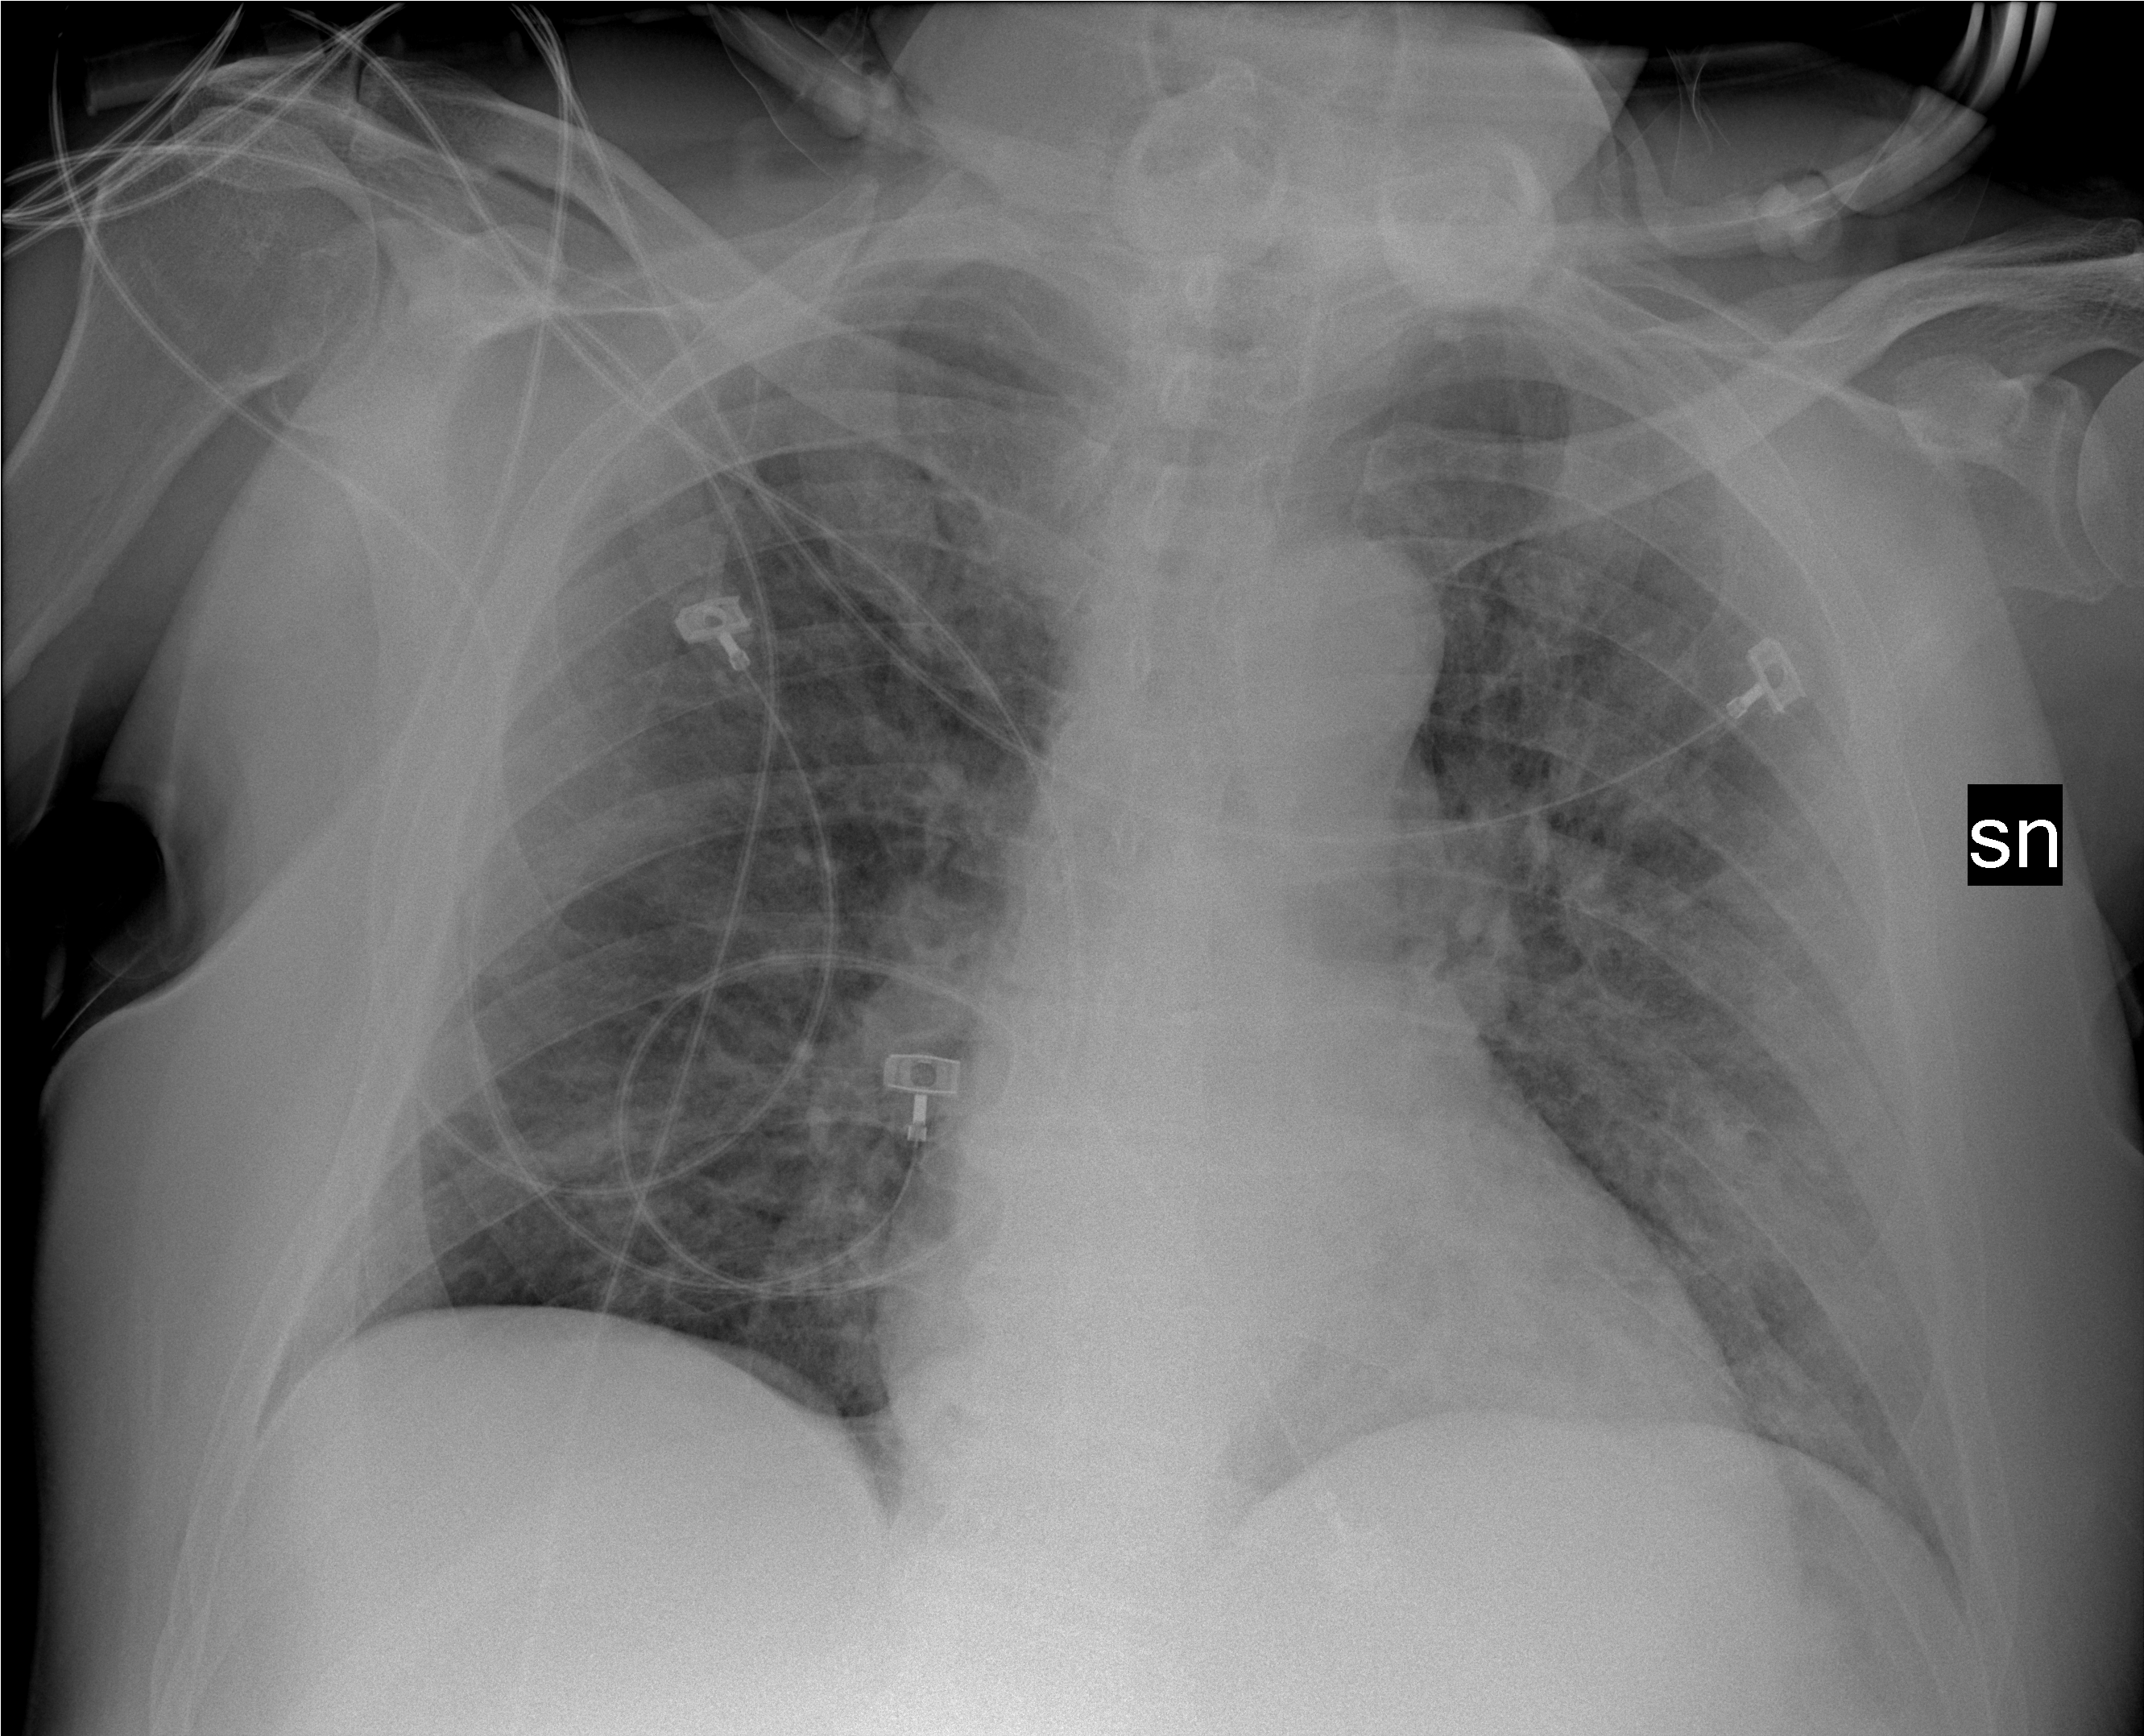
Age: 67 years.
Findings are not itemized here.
Examination: chest X-ray
Sex: male
COVID-19 swab: positive (virus detected)
Radiologist review: abnormal (finding recorded)